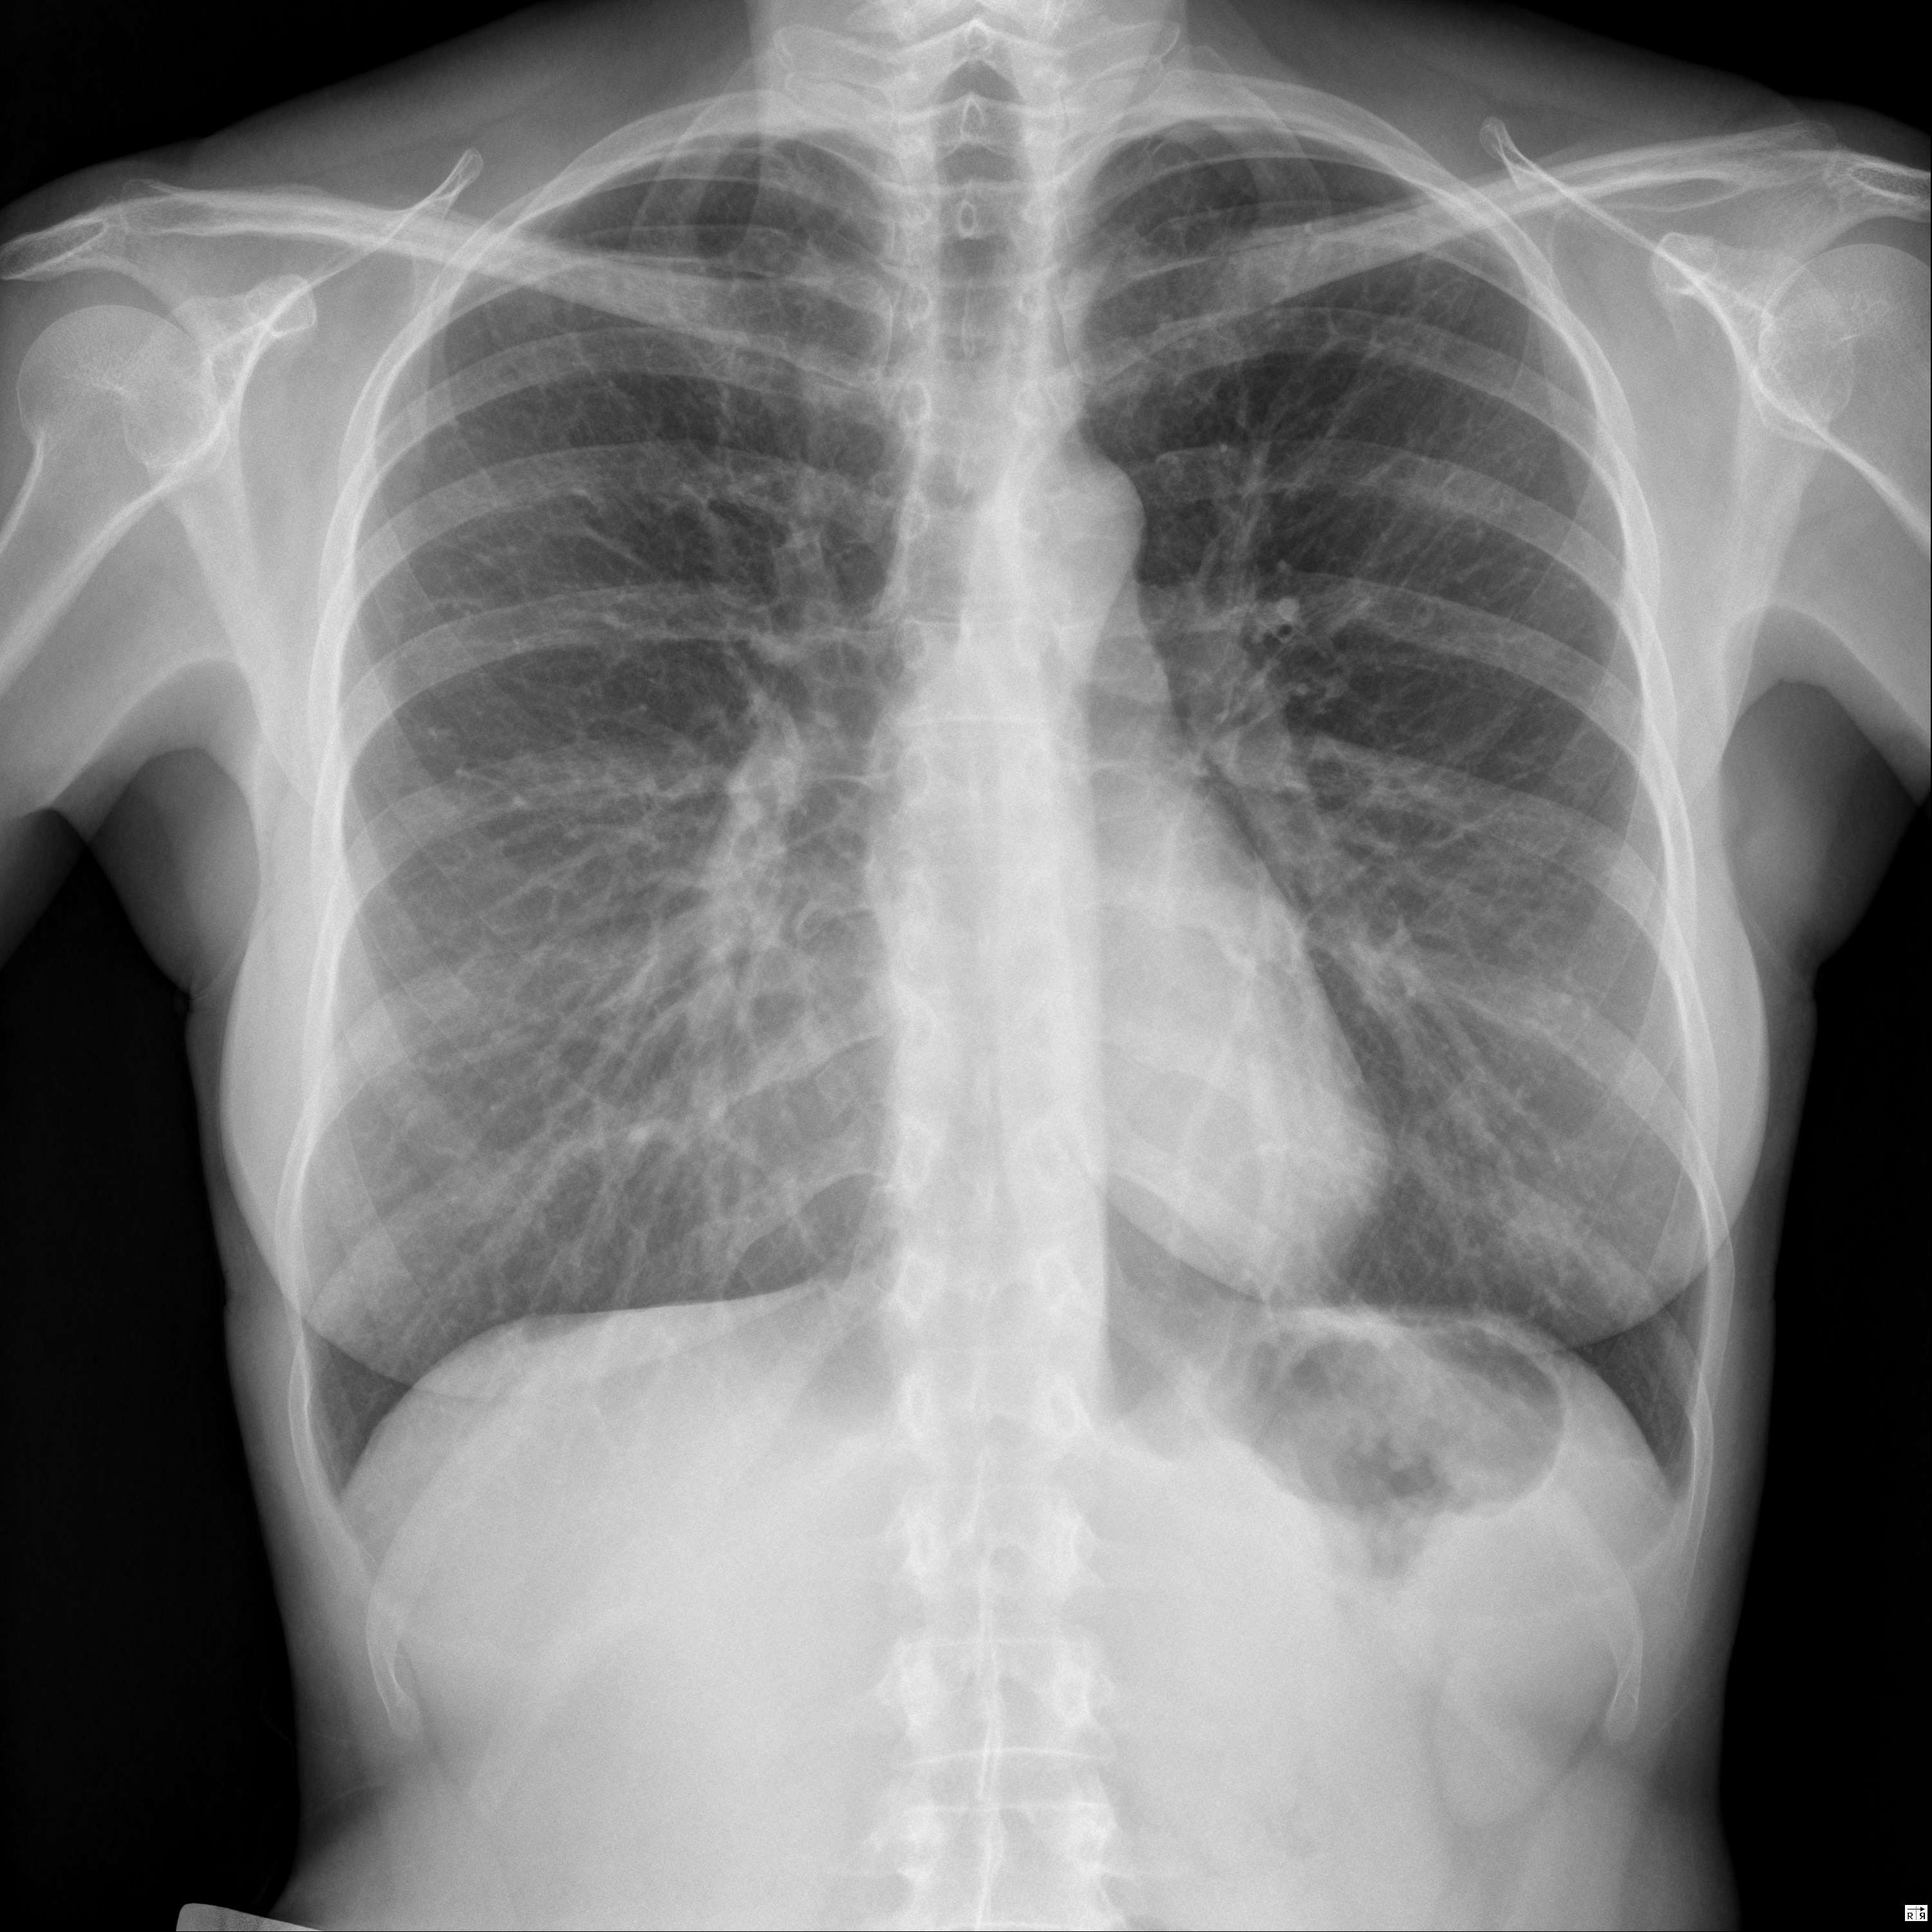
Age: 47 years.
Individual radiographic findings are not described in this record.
Study: chest radiograph
View: PA (posteroanterior)
Patient sex: female
SARS-CoV-2 swab result: negative (virus not detected)